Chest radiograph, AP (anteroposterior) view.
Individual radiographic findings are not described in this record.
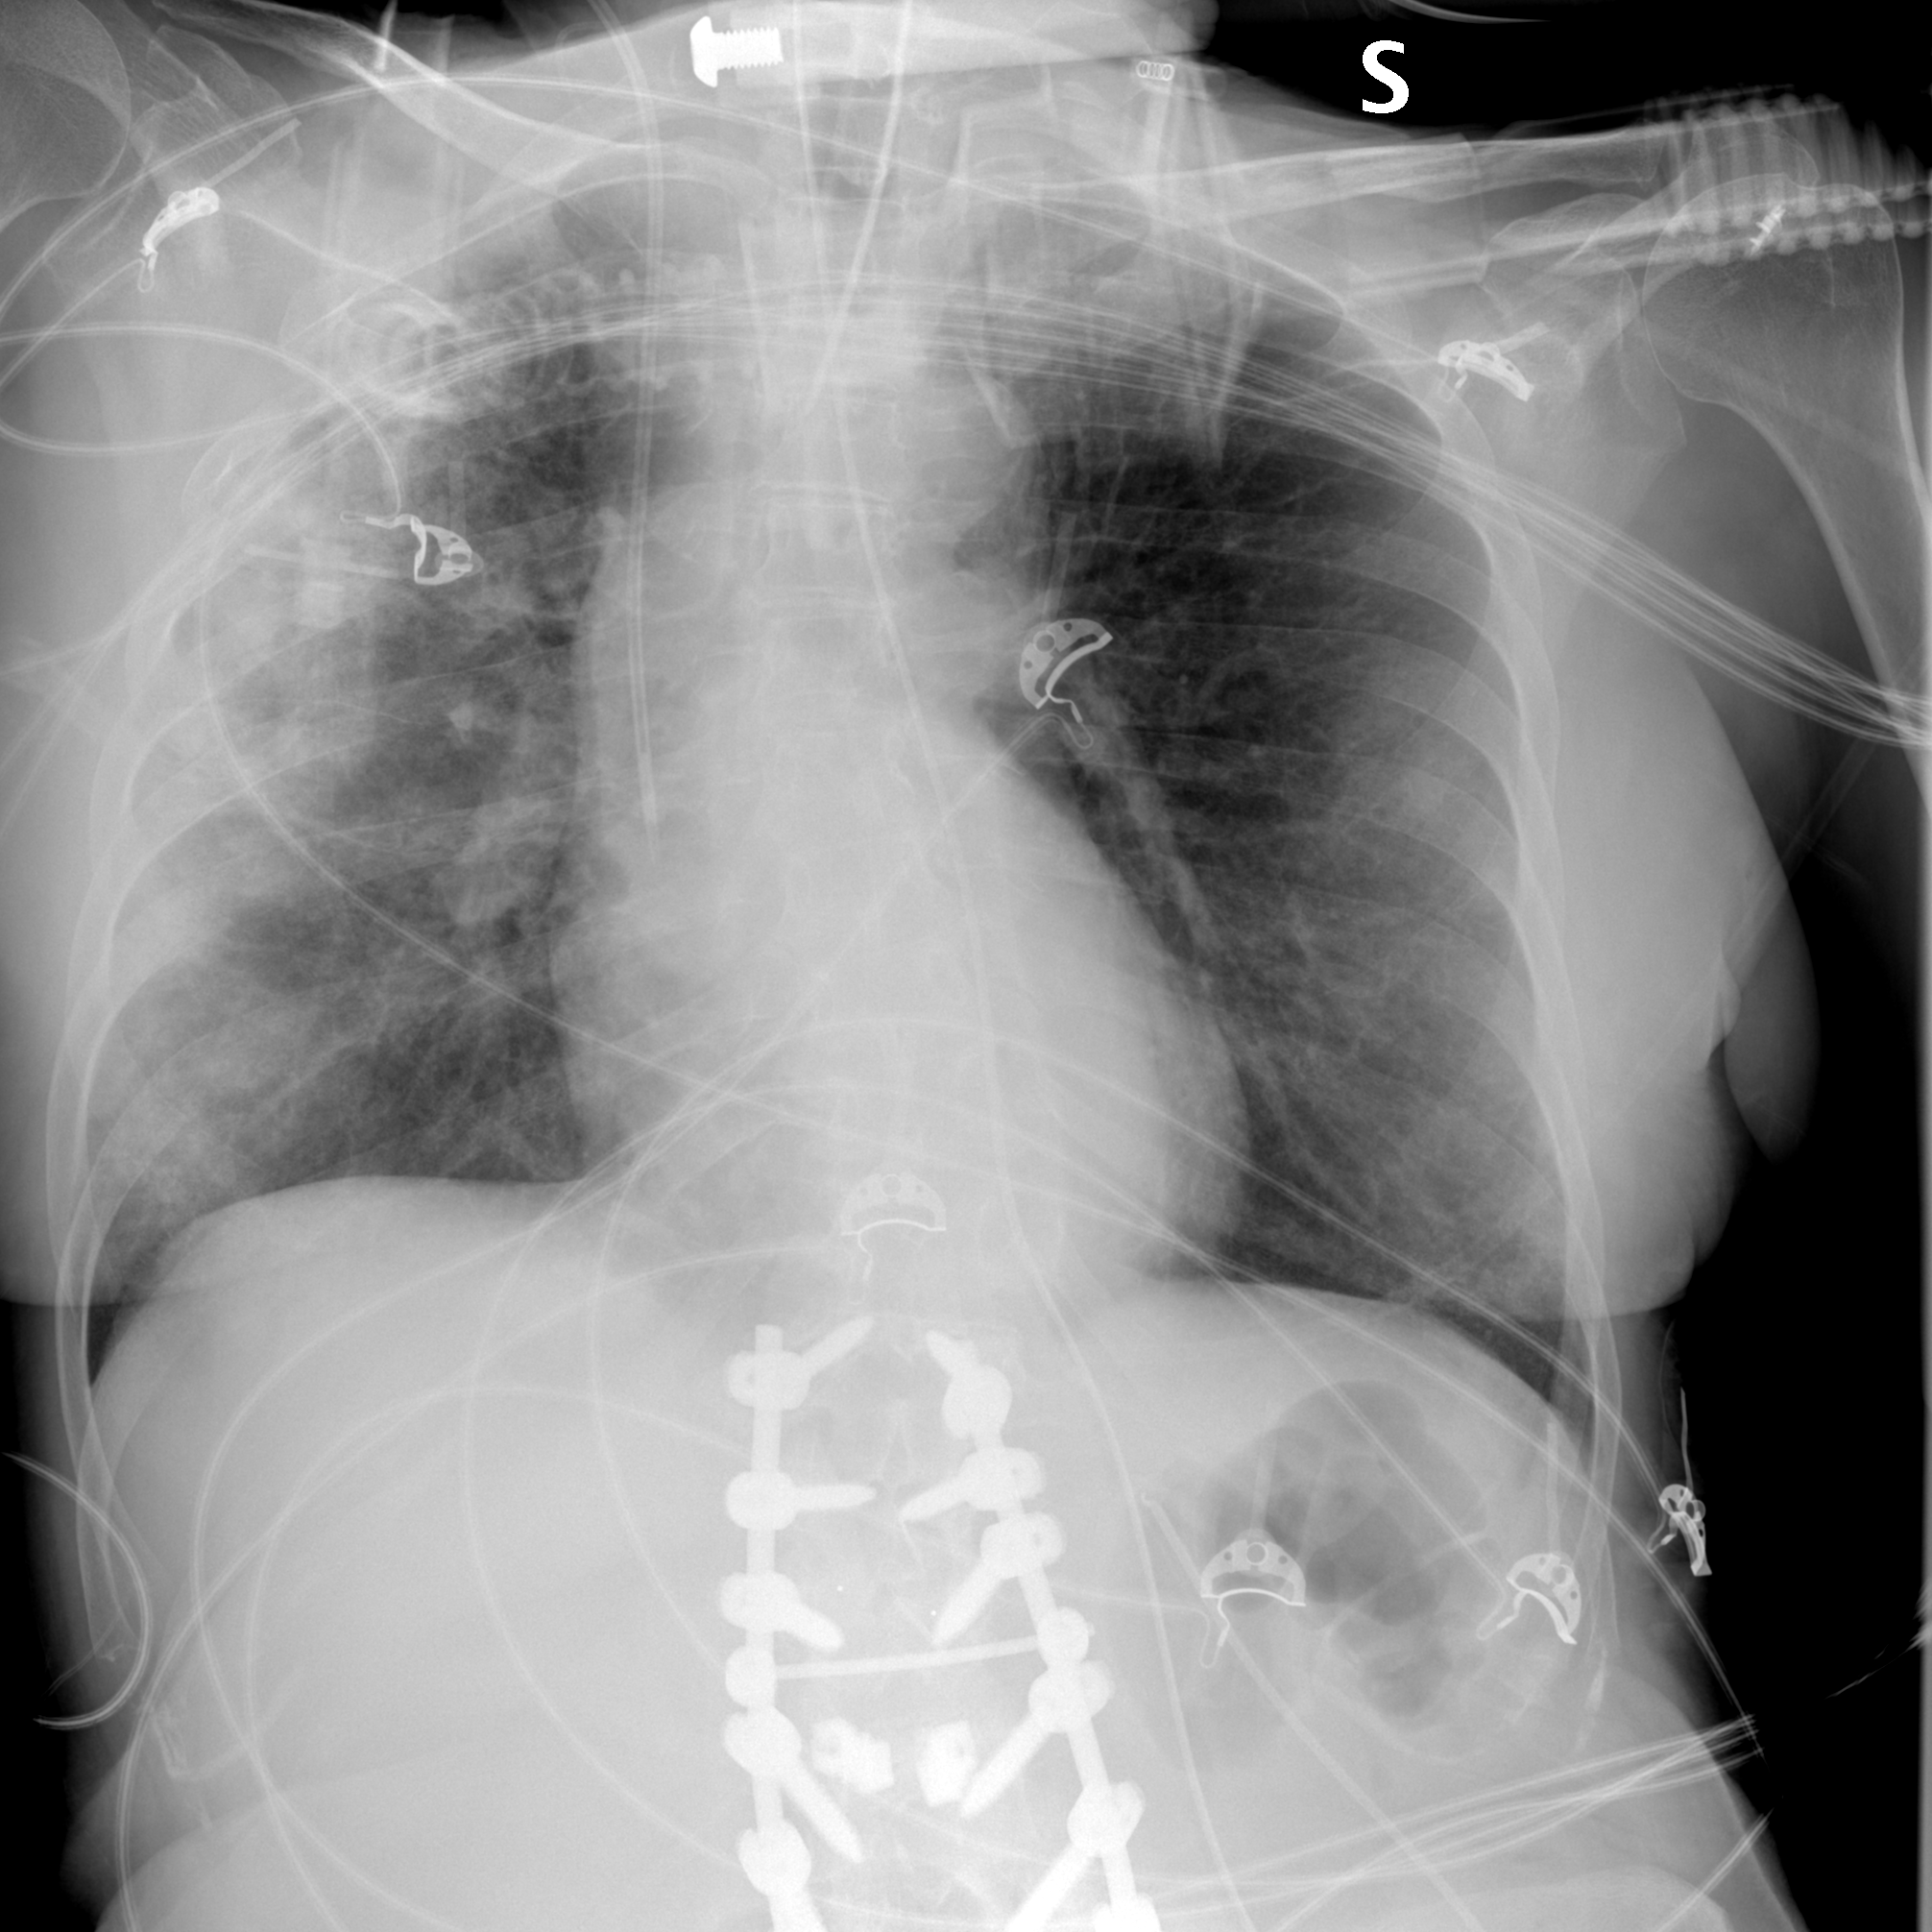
{"sars_cov_2_swab": "positive"}